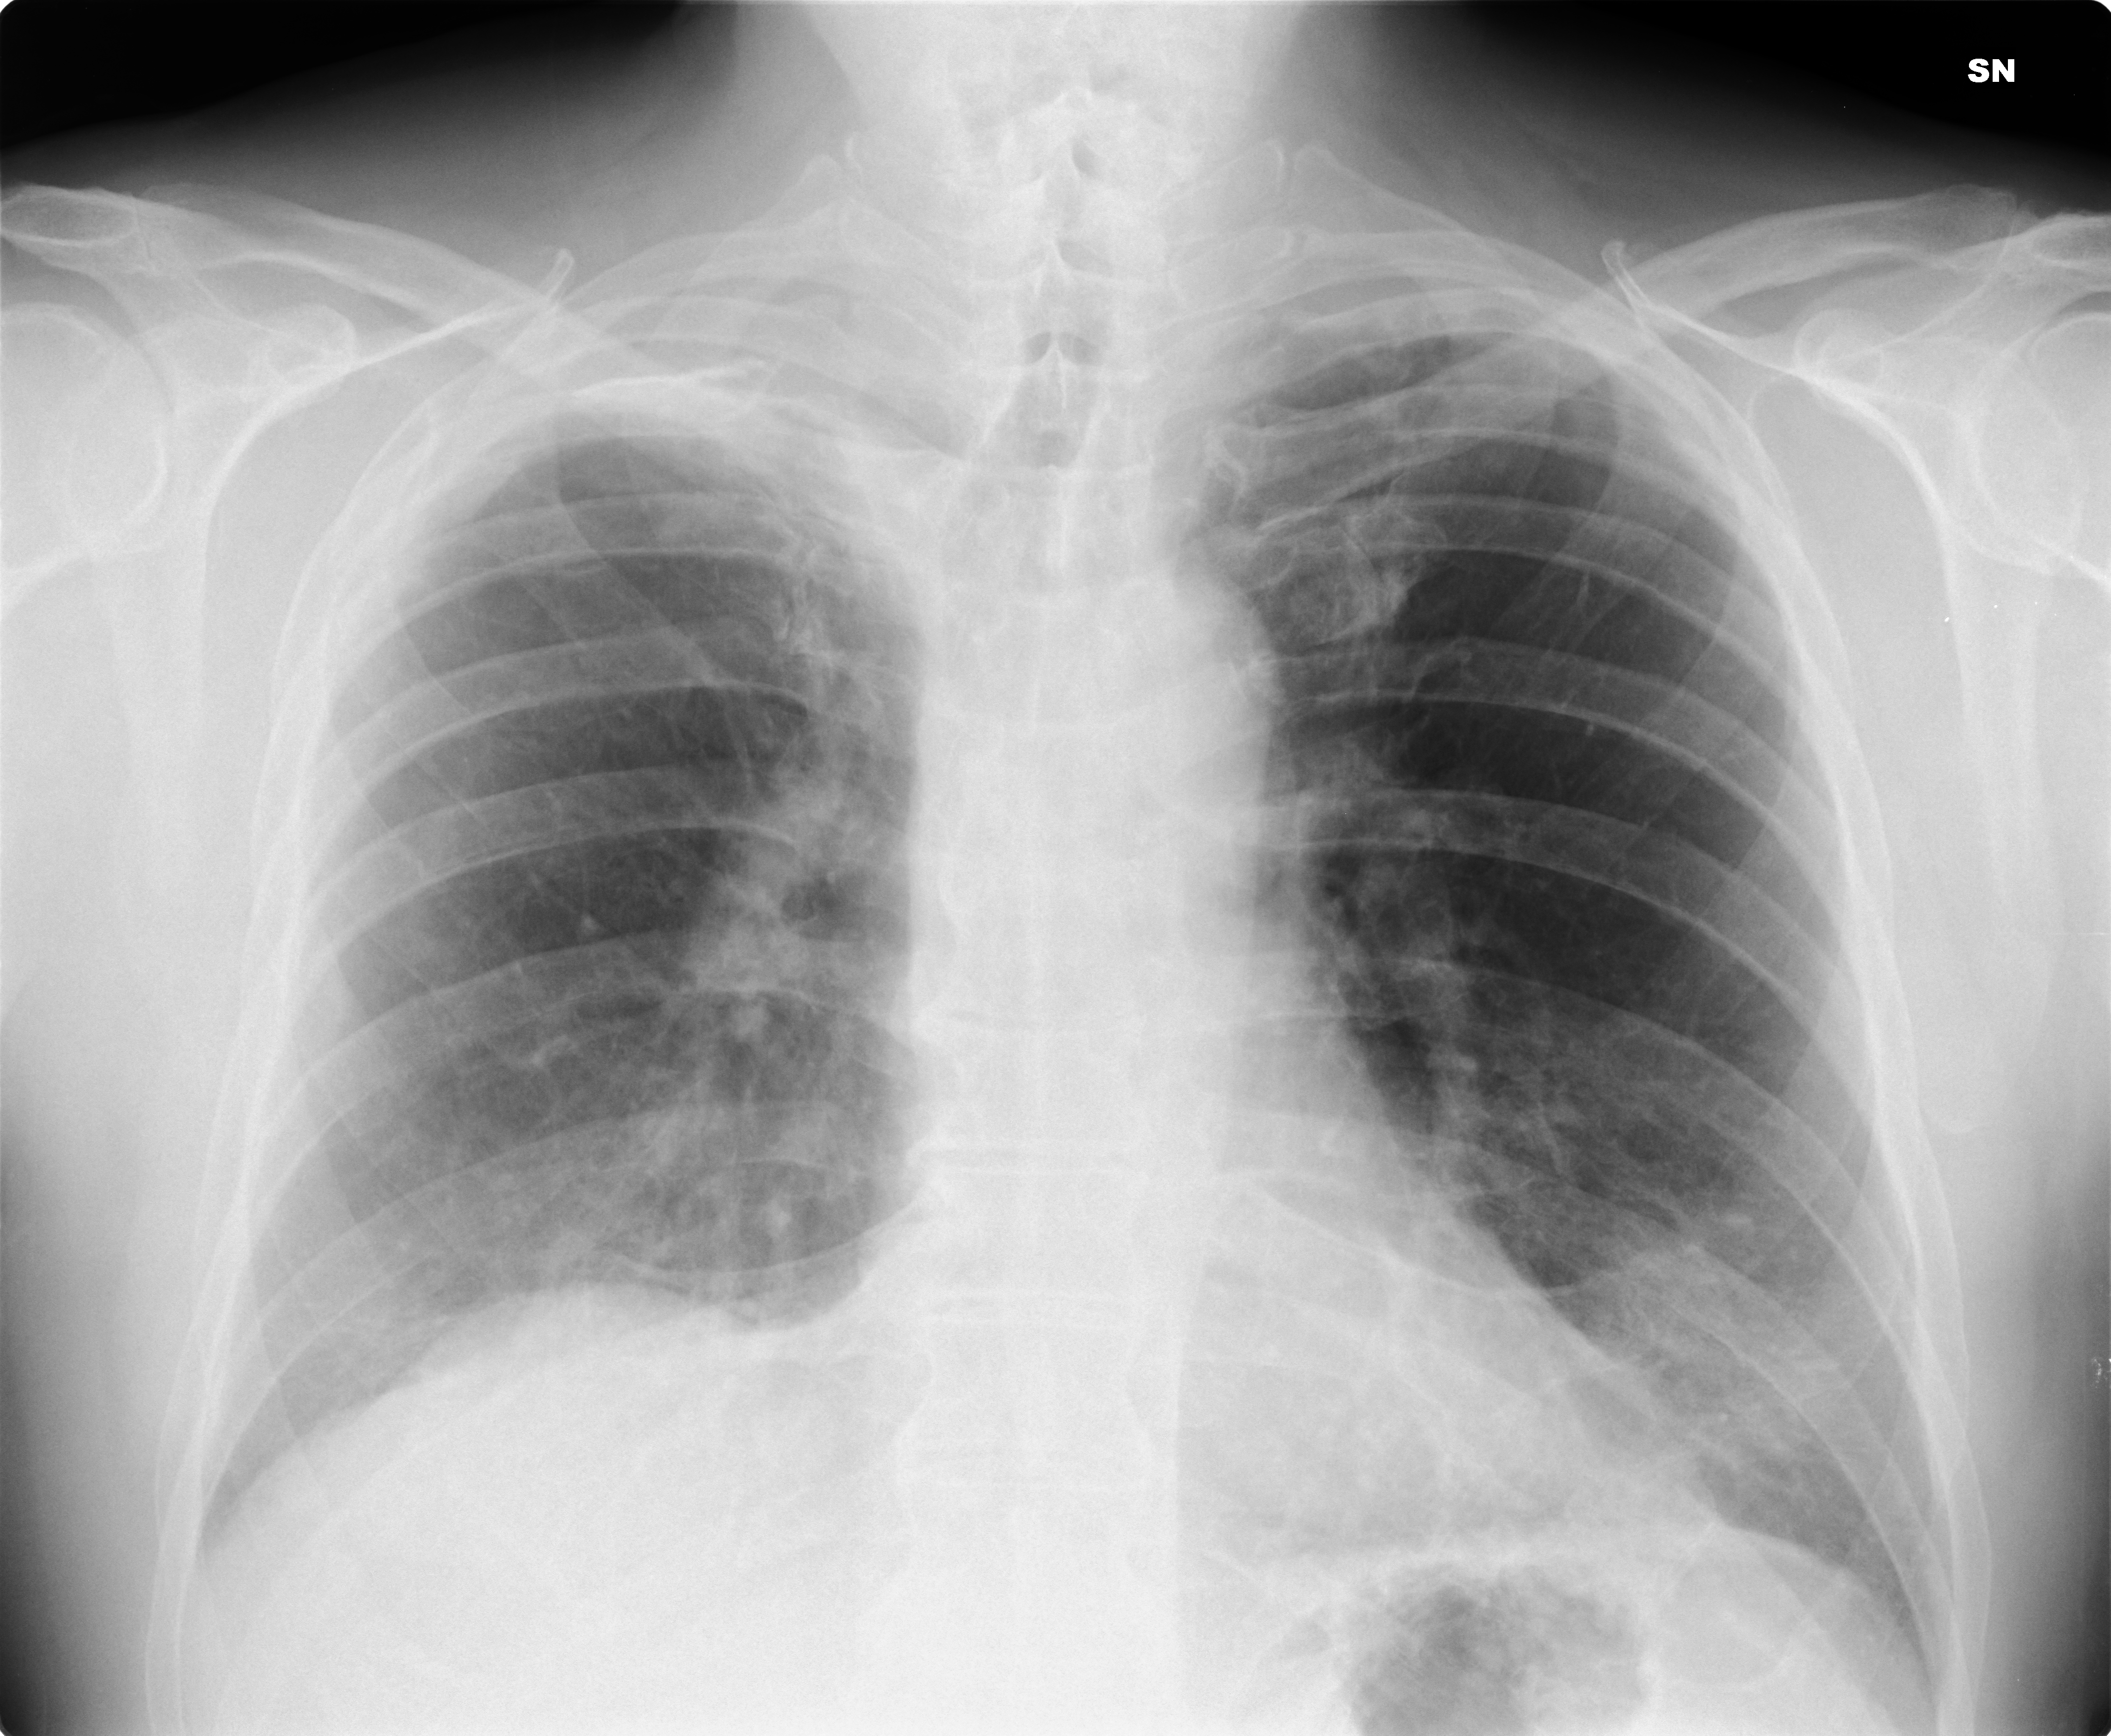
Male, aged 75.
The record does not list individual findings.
Chest X-ray (CXR).
A nasopharyngeal swab confirmed SARS-CoV-2 infection in this patient.
Review by radiologists found no apparent lung pathology.